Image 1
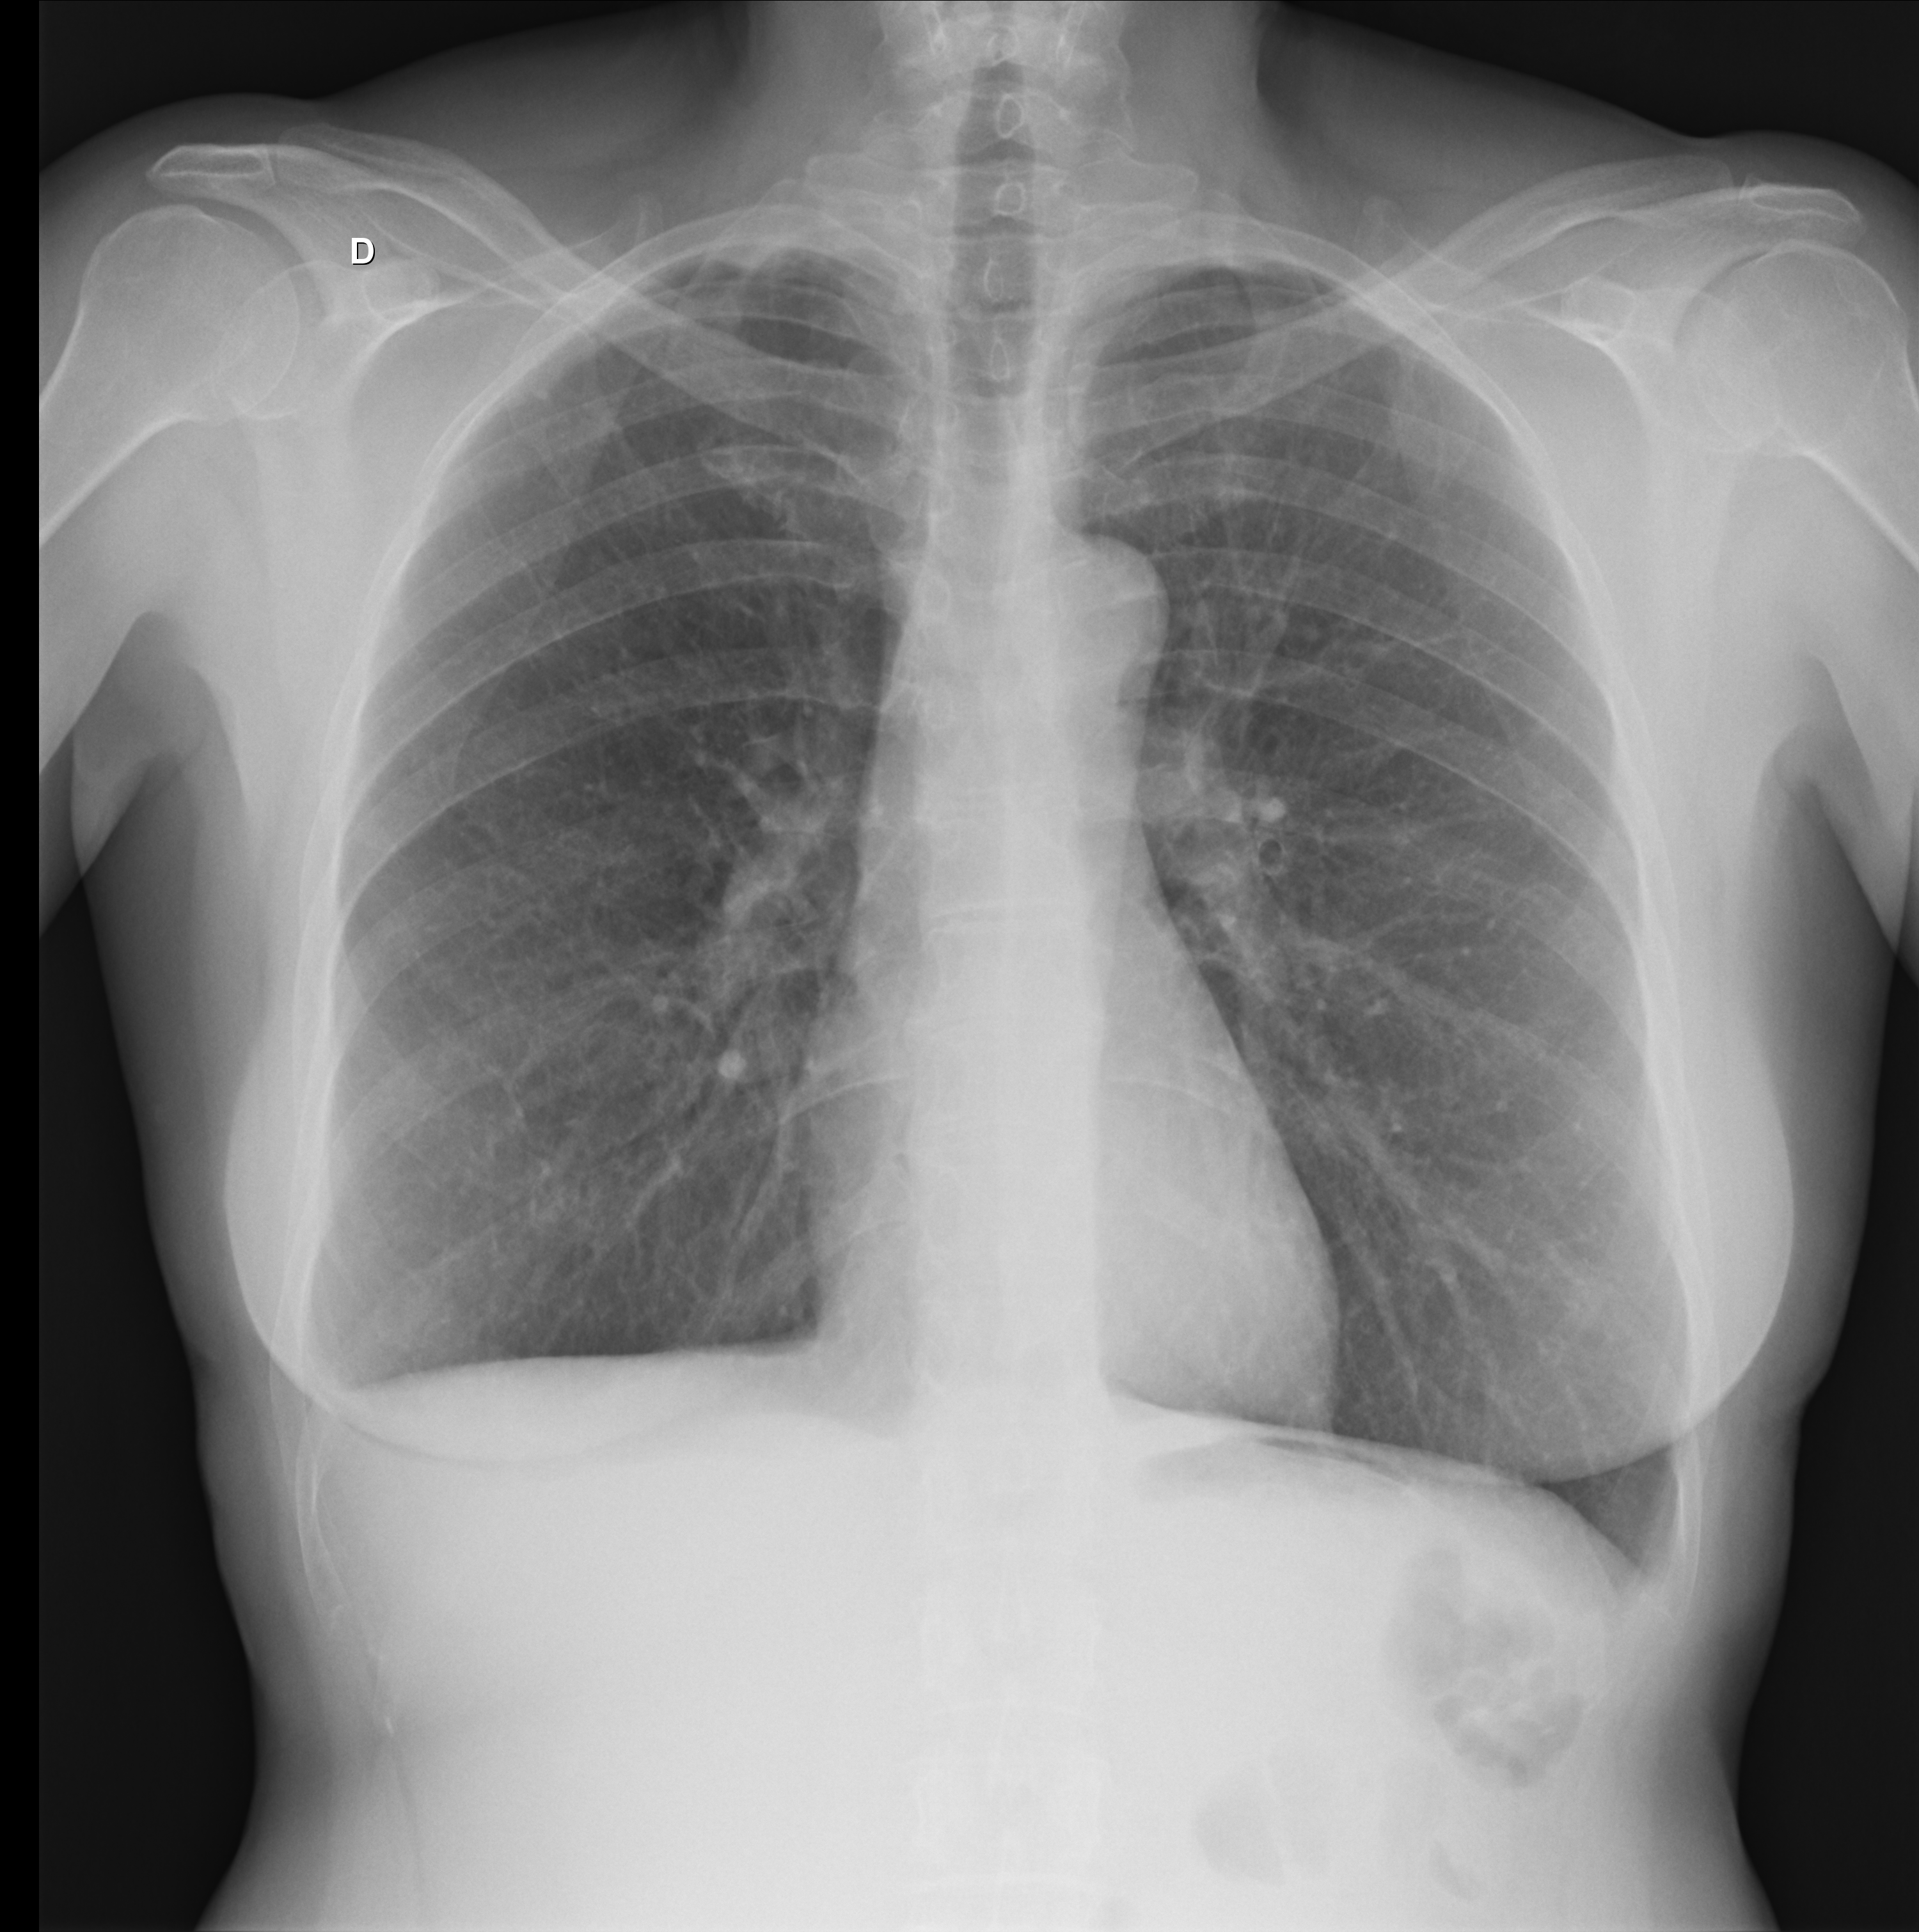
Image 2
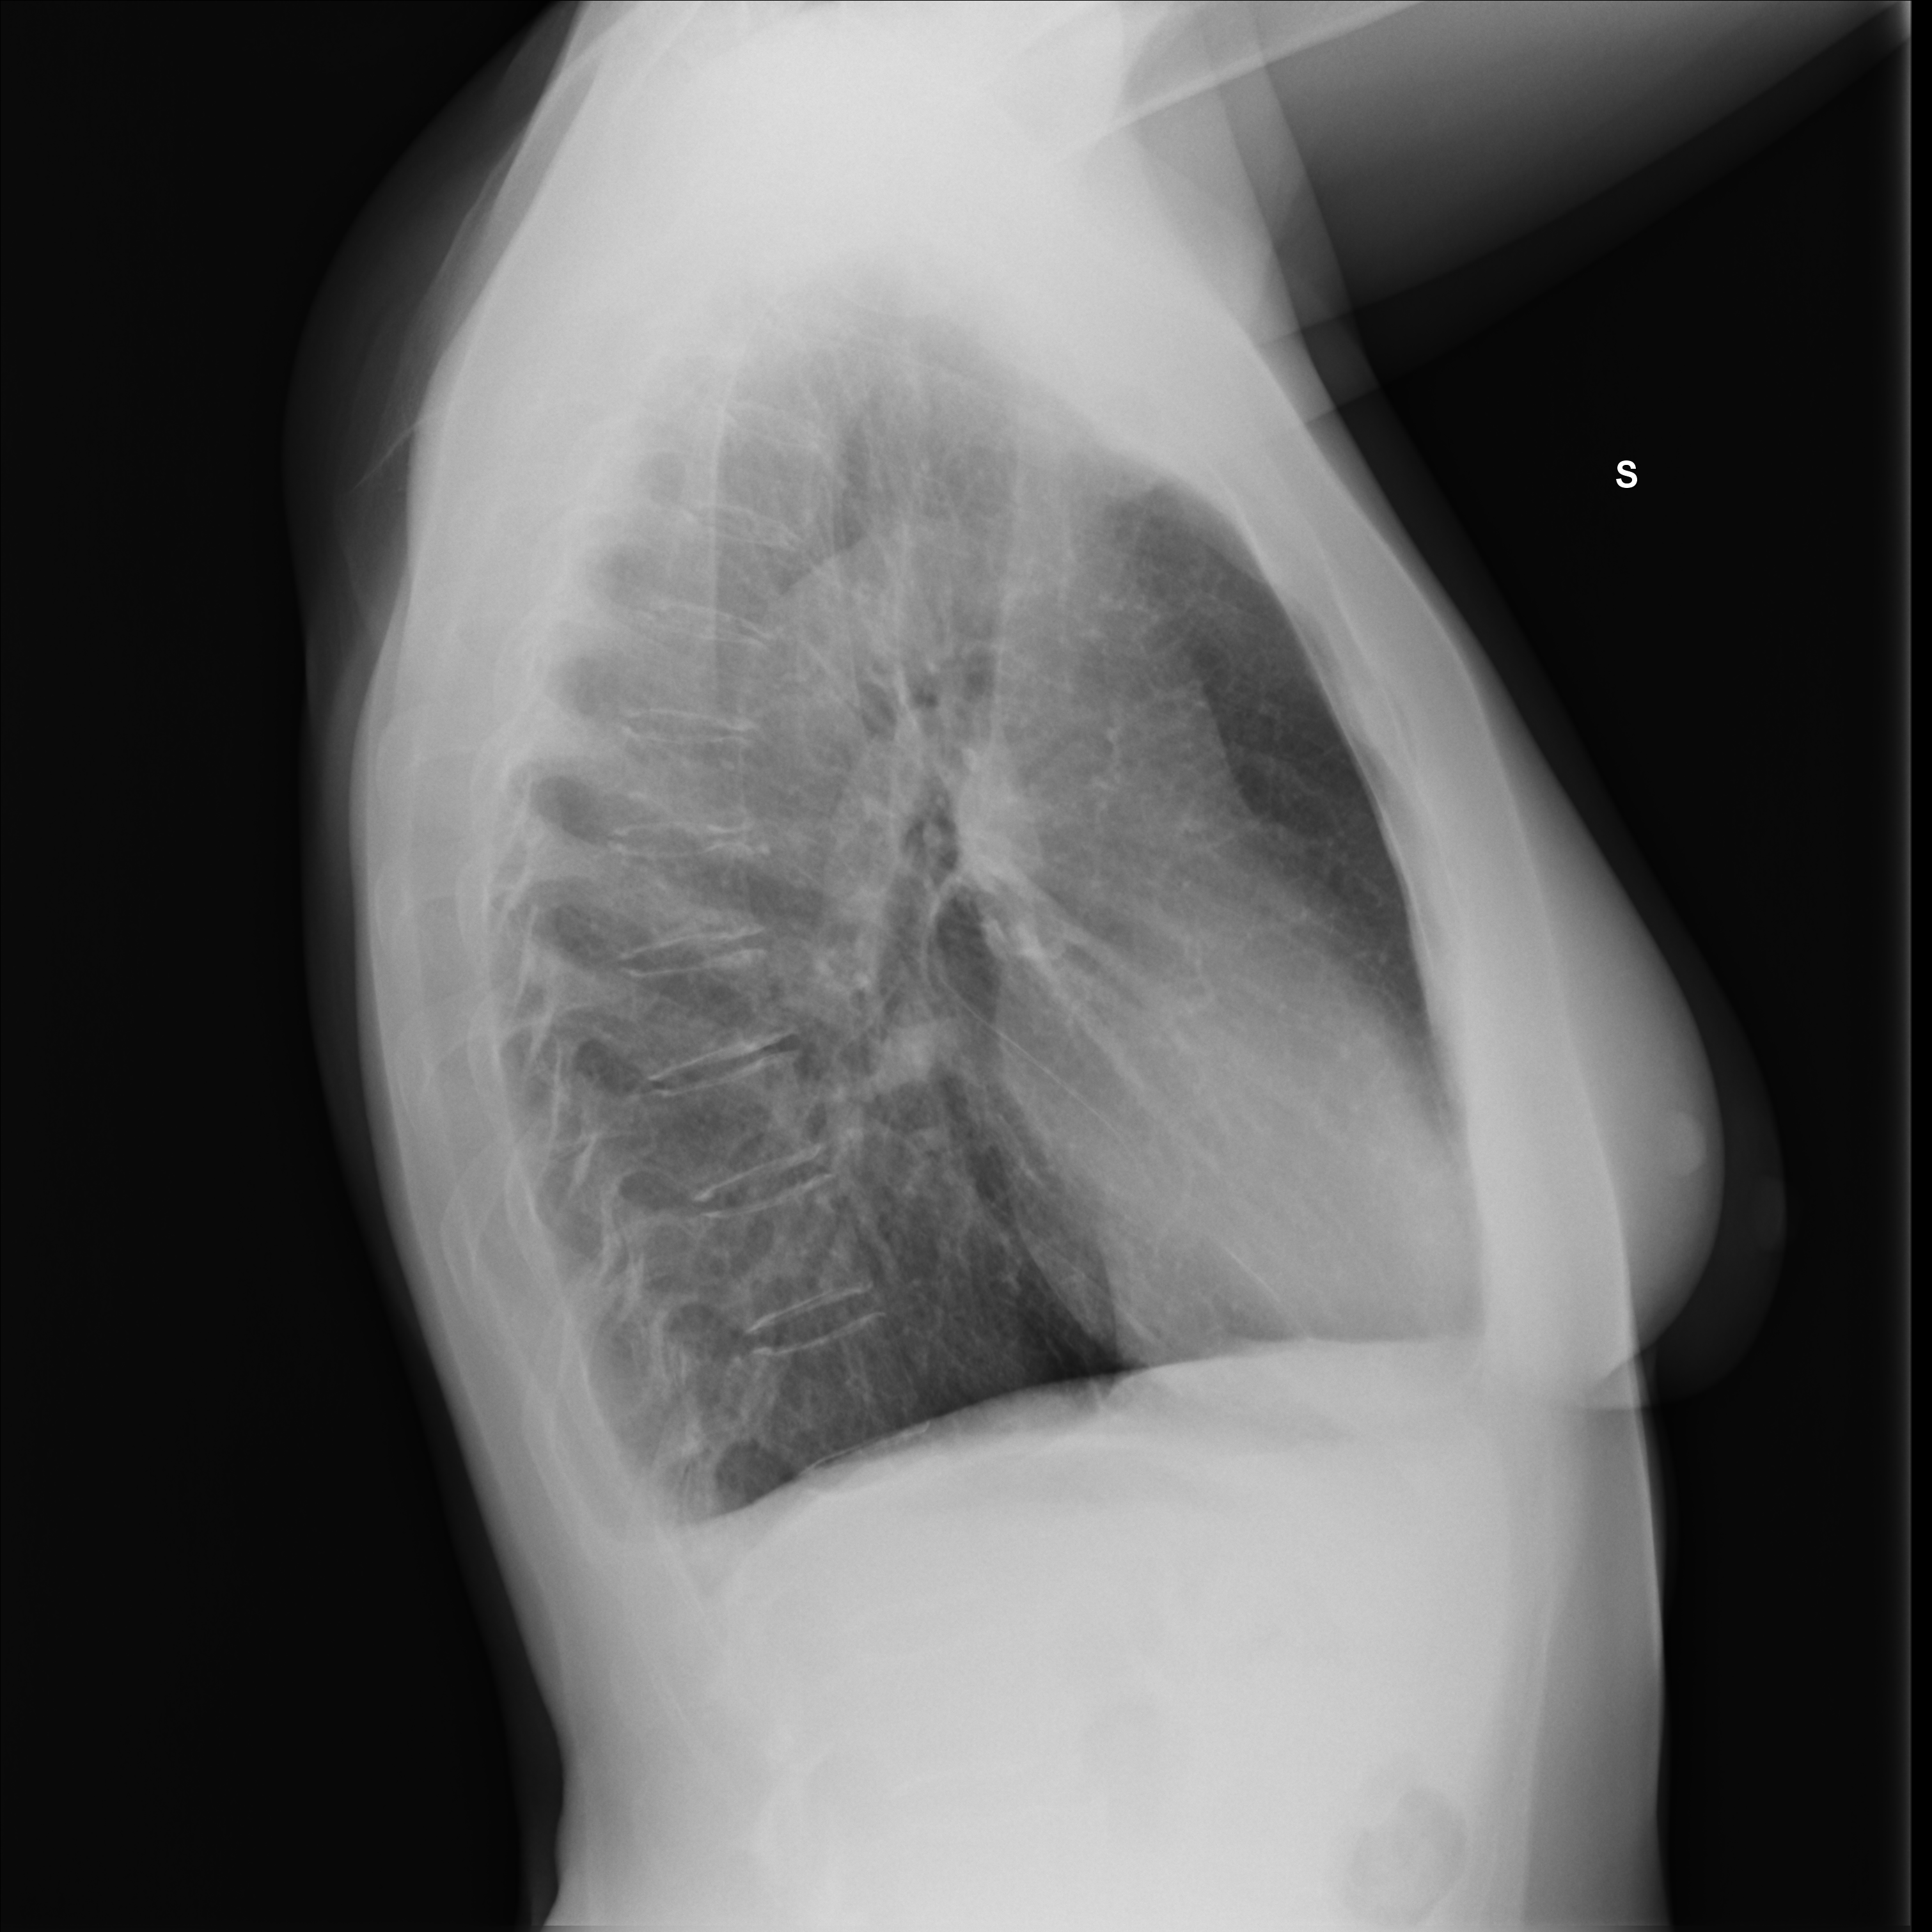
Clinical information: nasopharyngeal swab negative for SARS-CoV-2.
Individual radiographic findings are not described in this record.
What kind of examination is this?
Chest X-ray, two images: PA (Image 1), lateral (Image 2).
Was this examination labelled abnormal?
No. No apparent lung pathology was recorded.